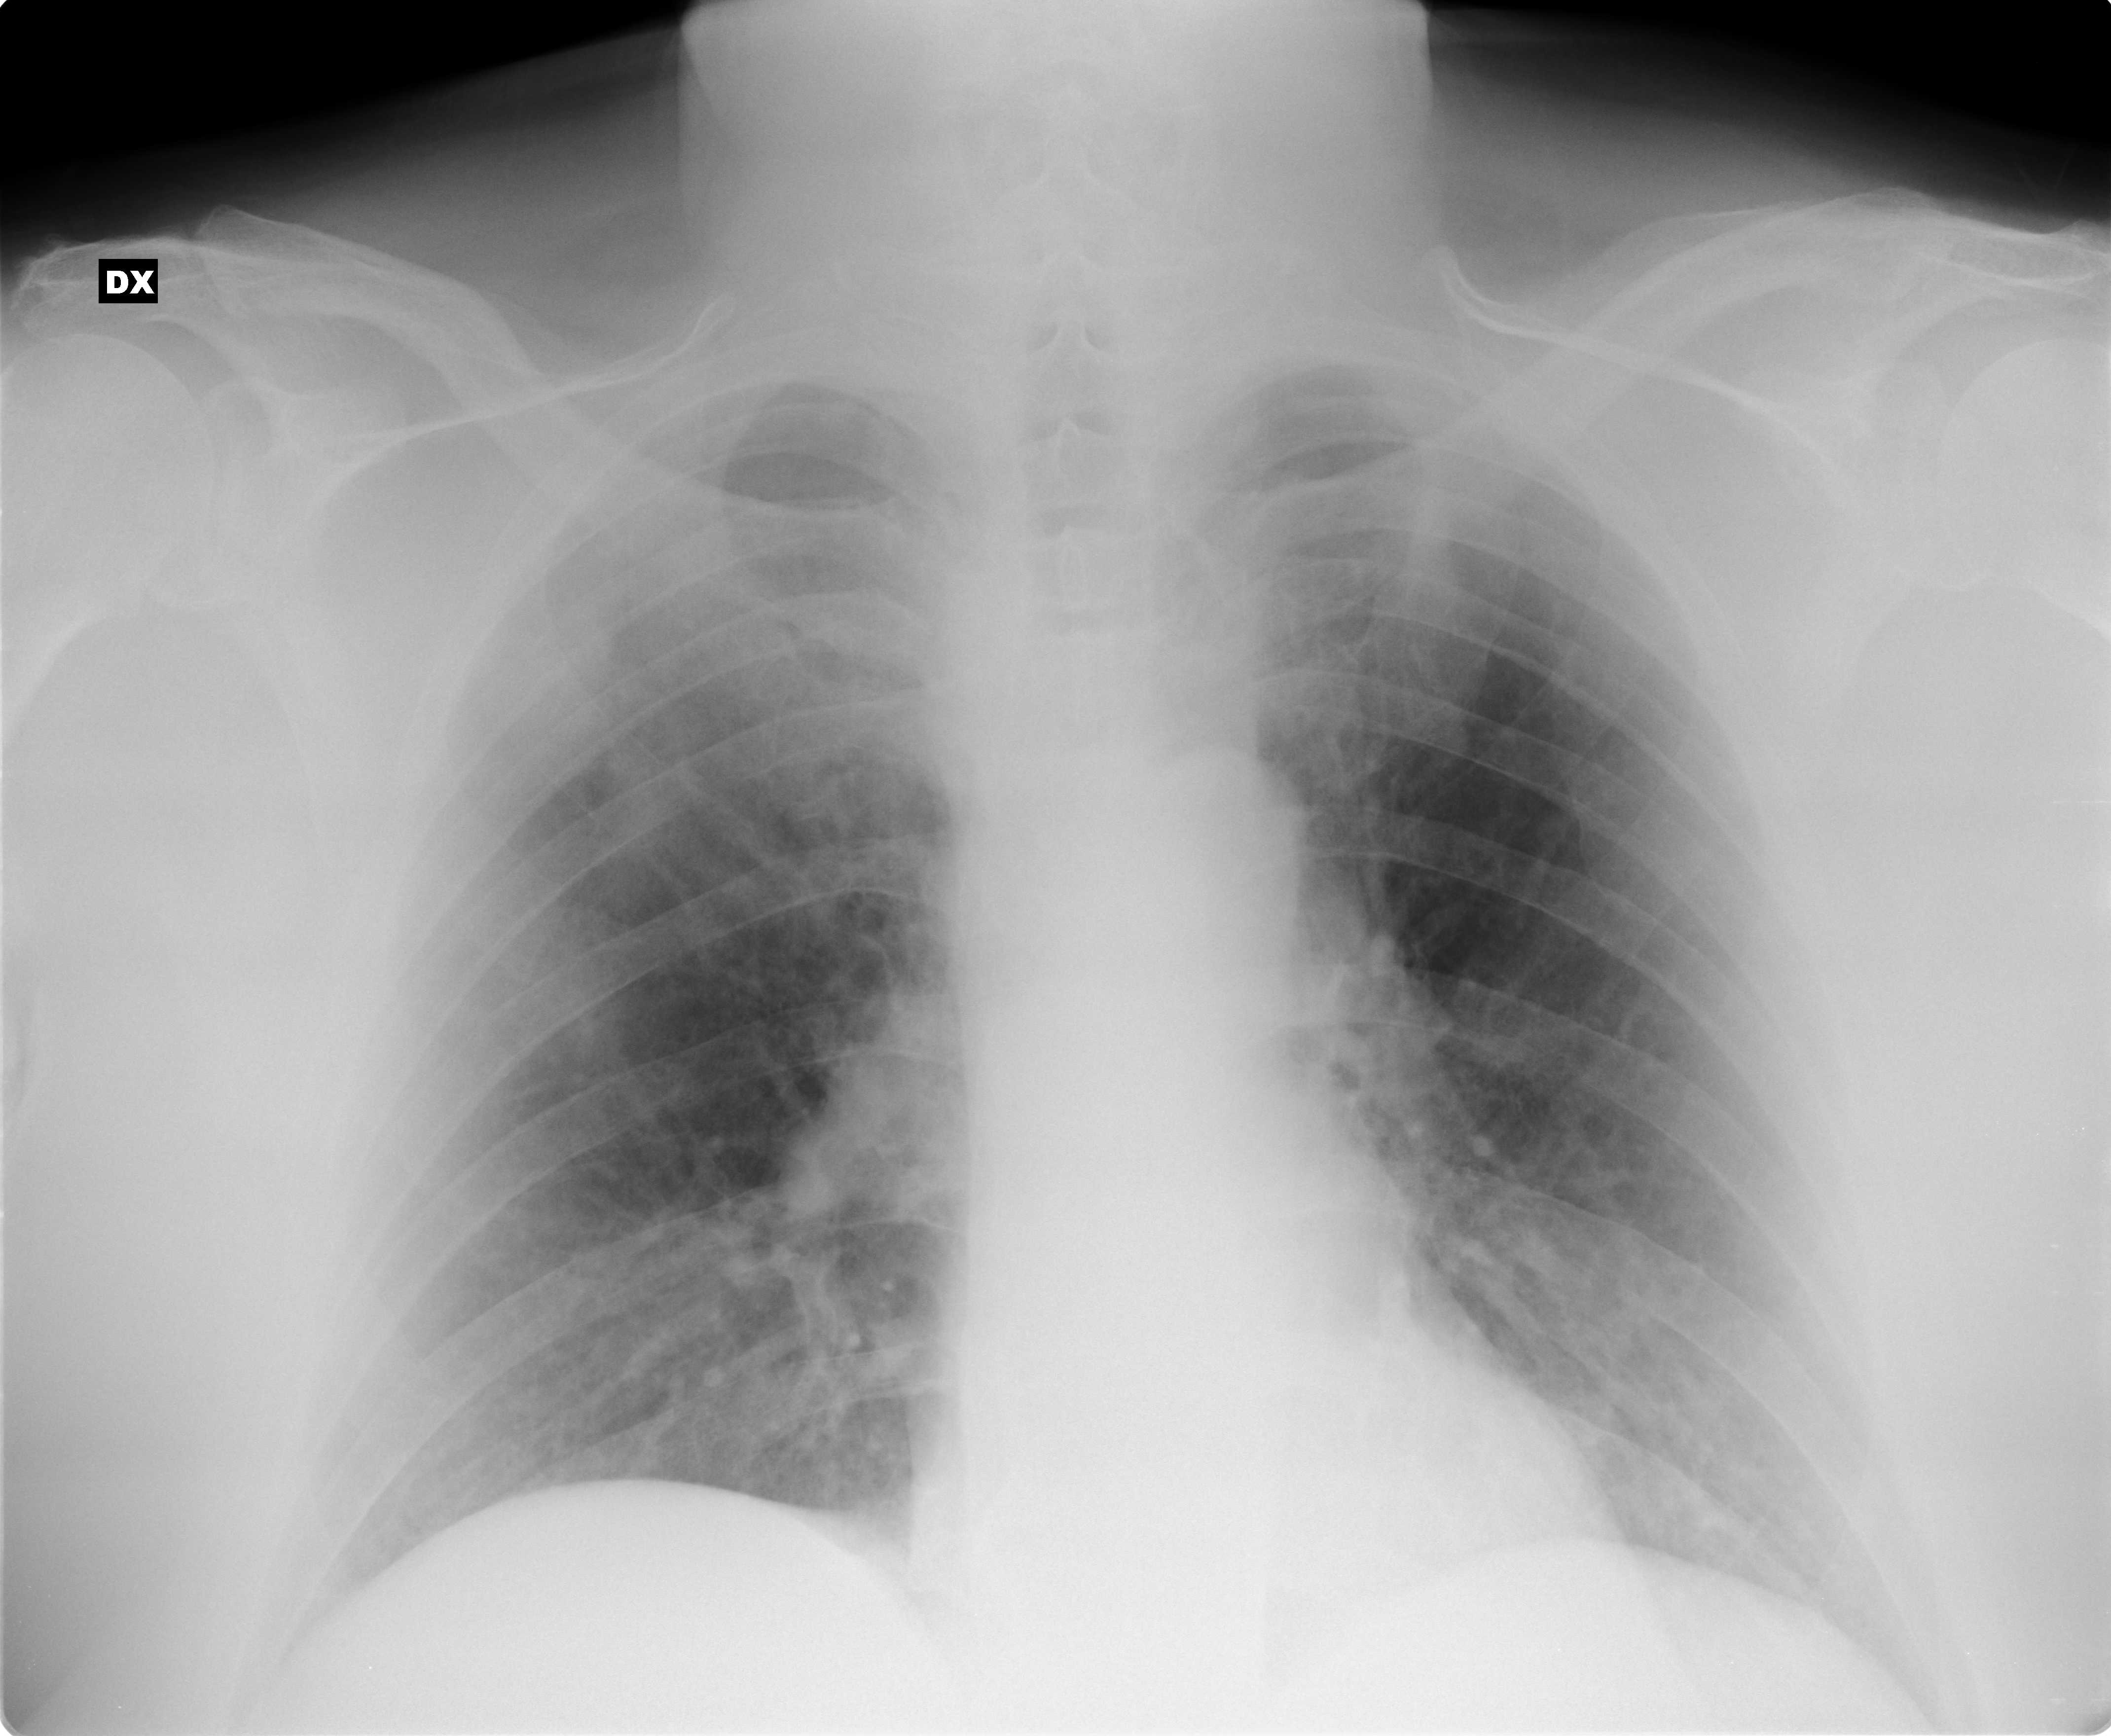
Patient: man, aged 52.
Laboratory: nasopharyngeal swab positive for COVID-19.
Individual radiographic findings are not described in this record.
Chest X-ray (CXR).
Radiologists classed the examination as showing a radiological finding.